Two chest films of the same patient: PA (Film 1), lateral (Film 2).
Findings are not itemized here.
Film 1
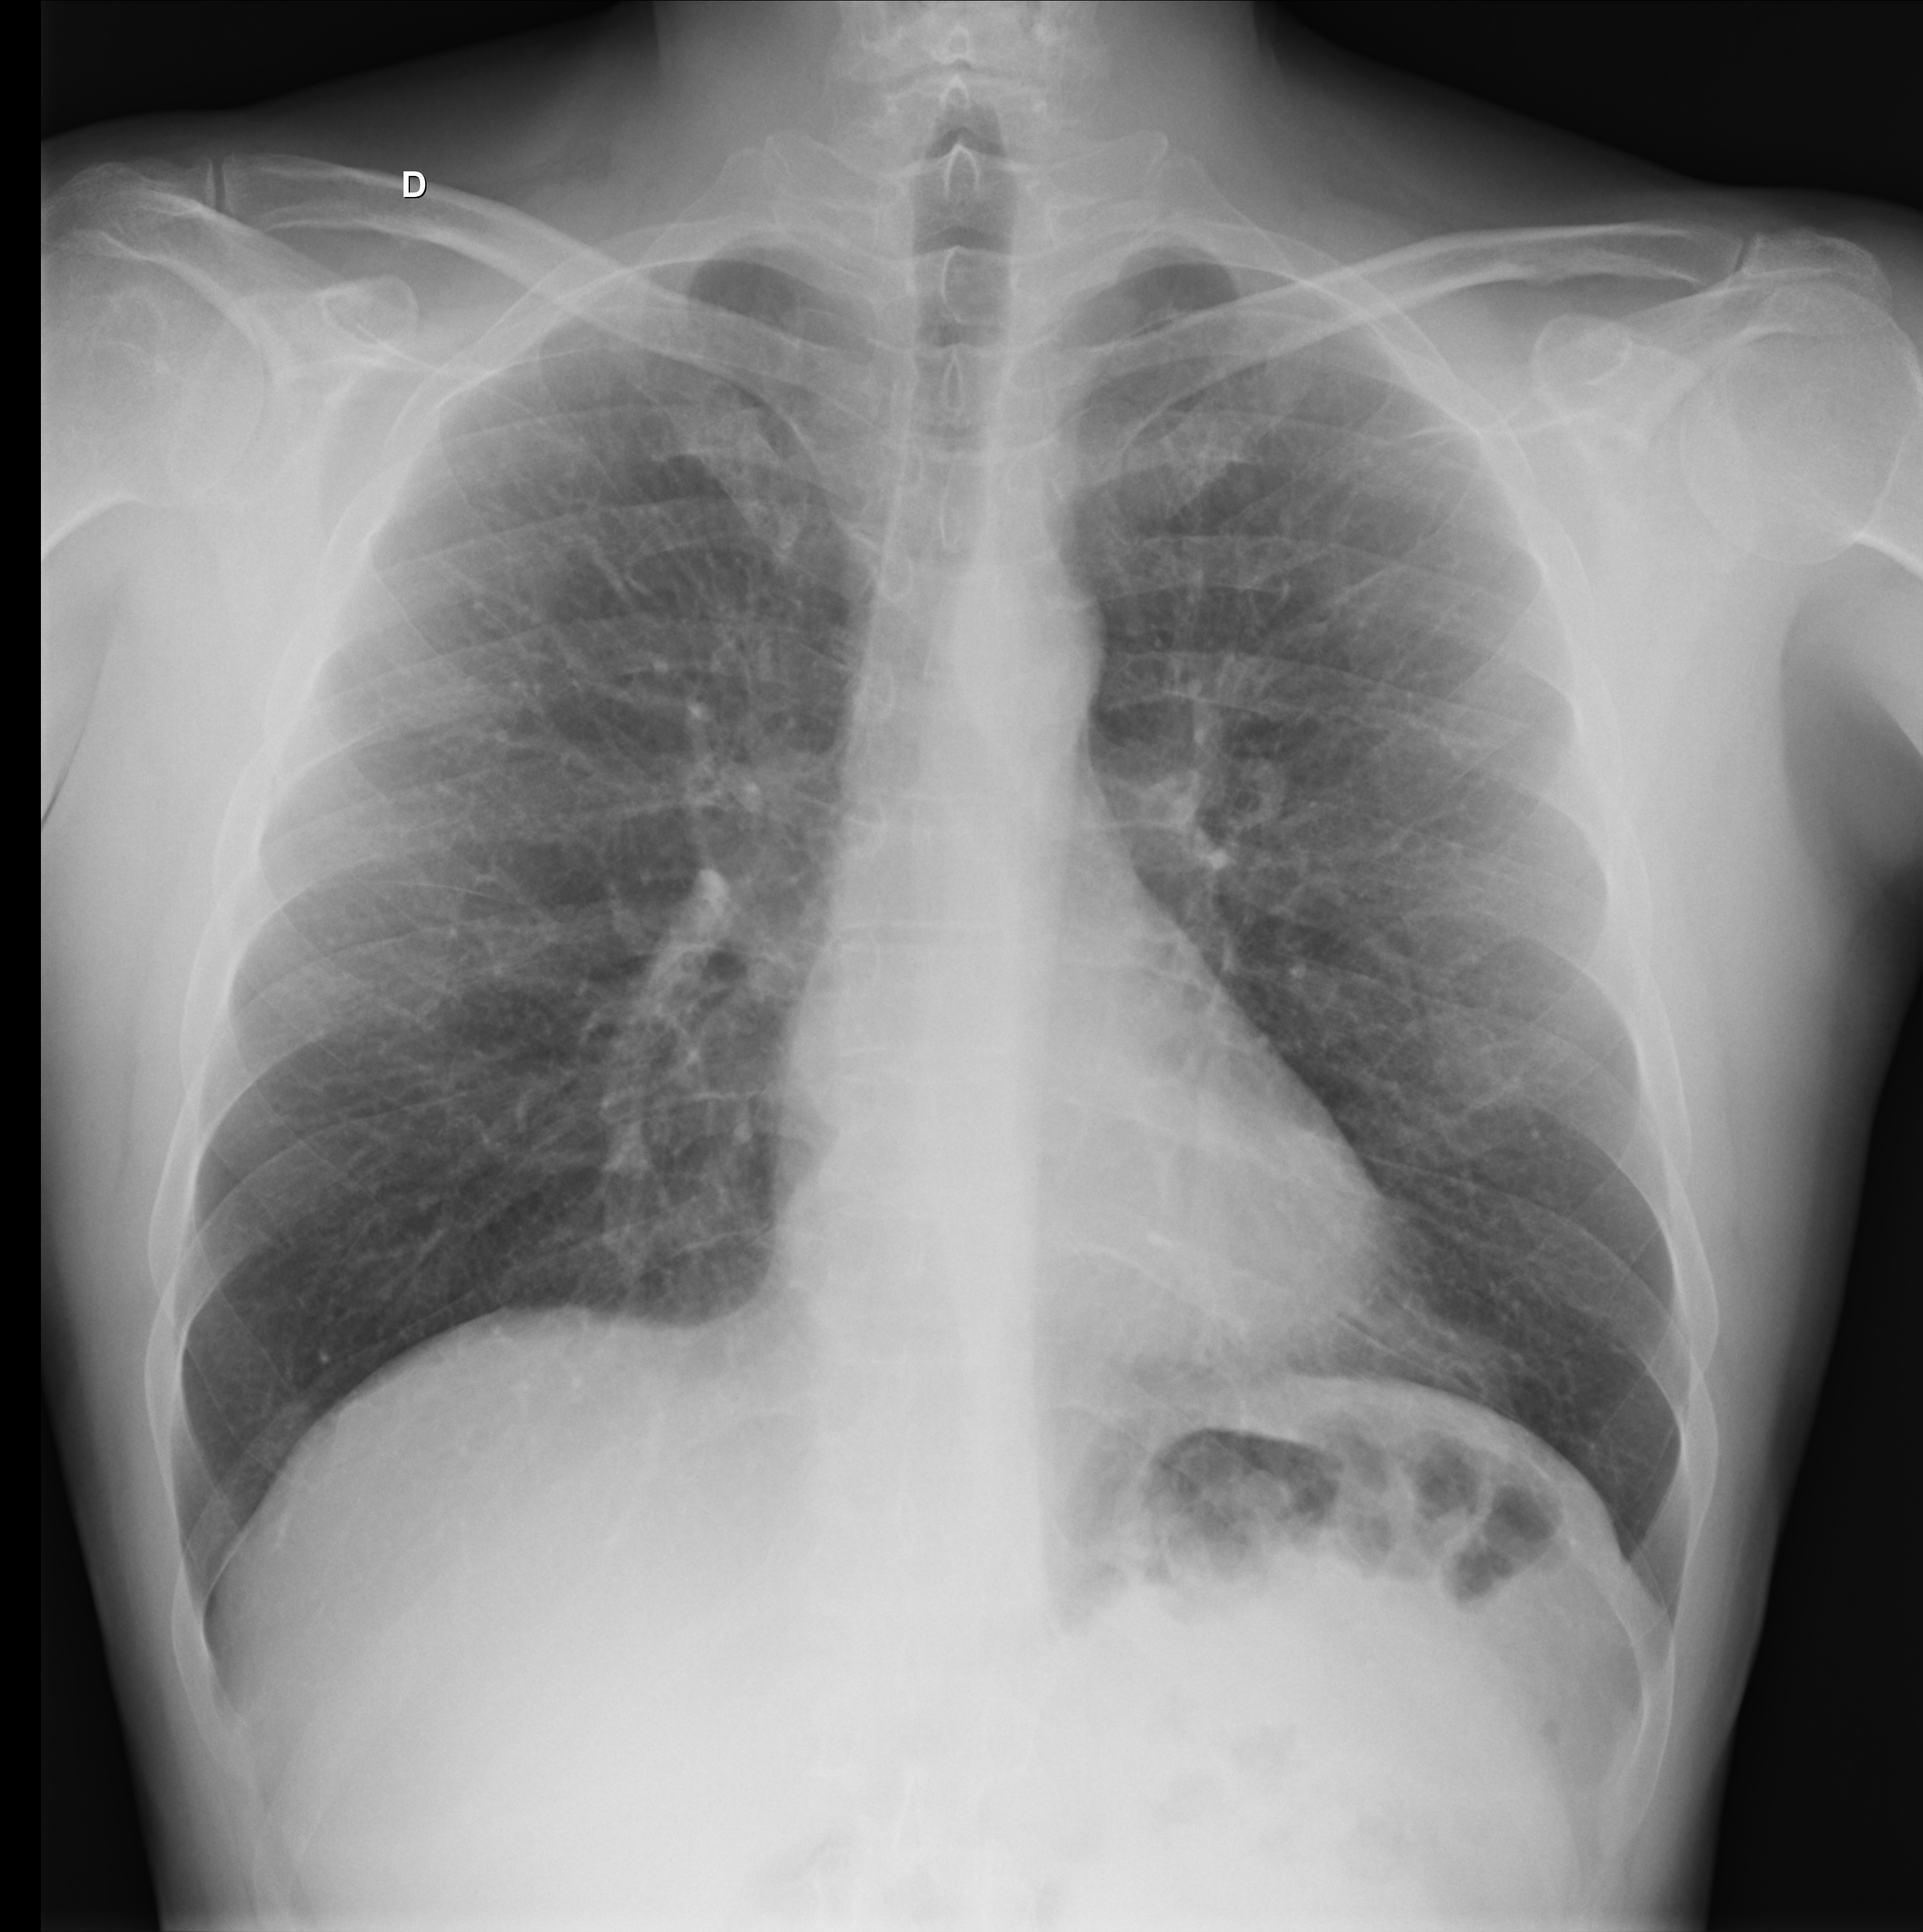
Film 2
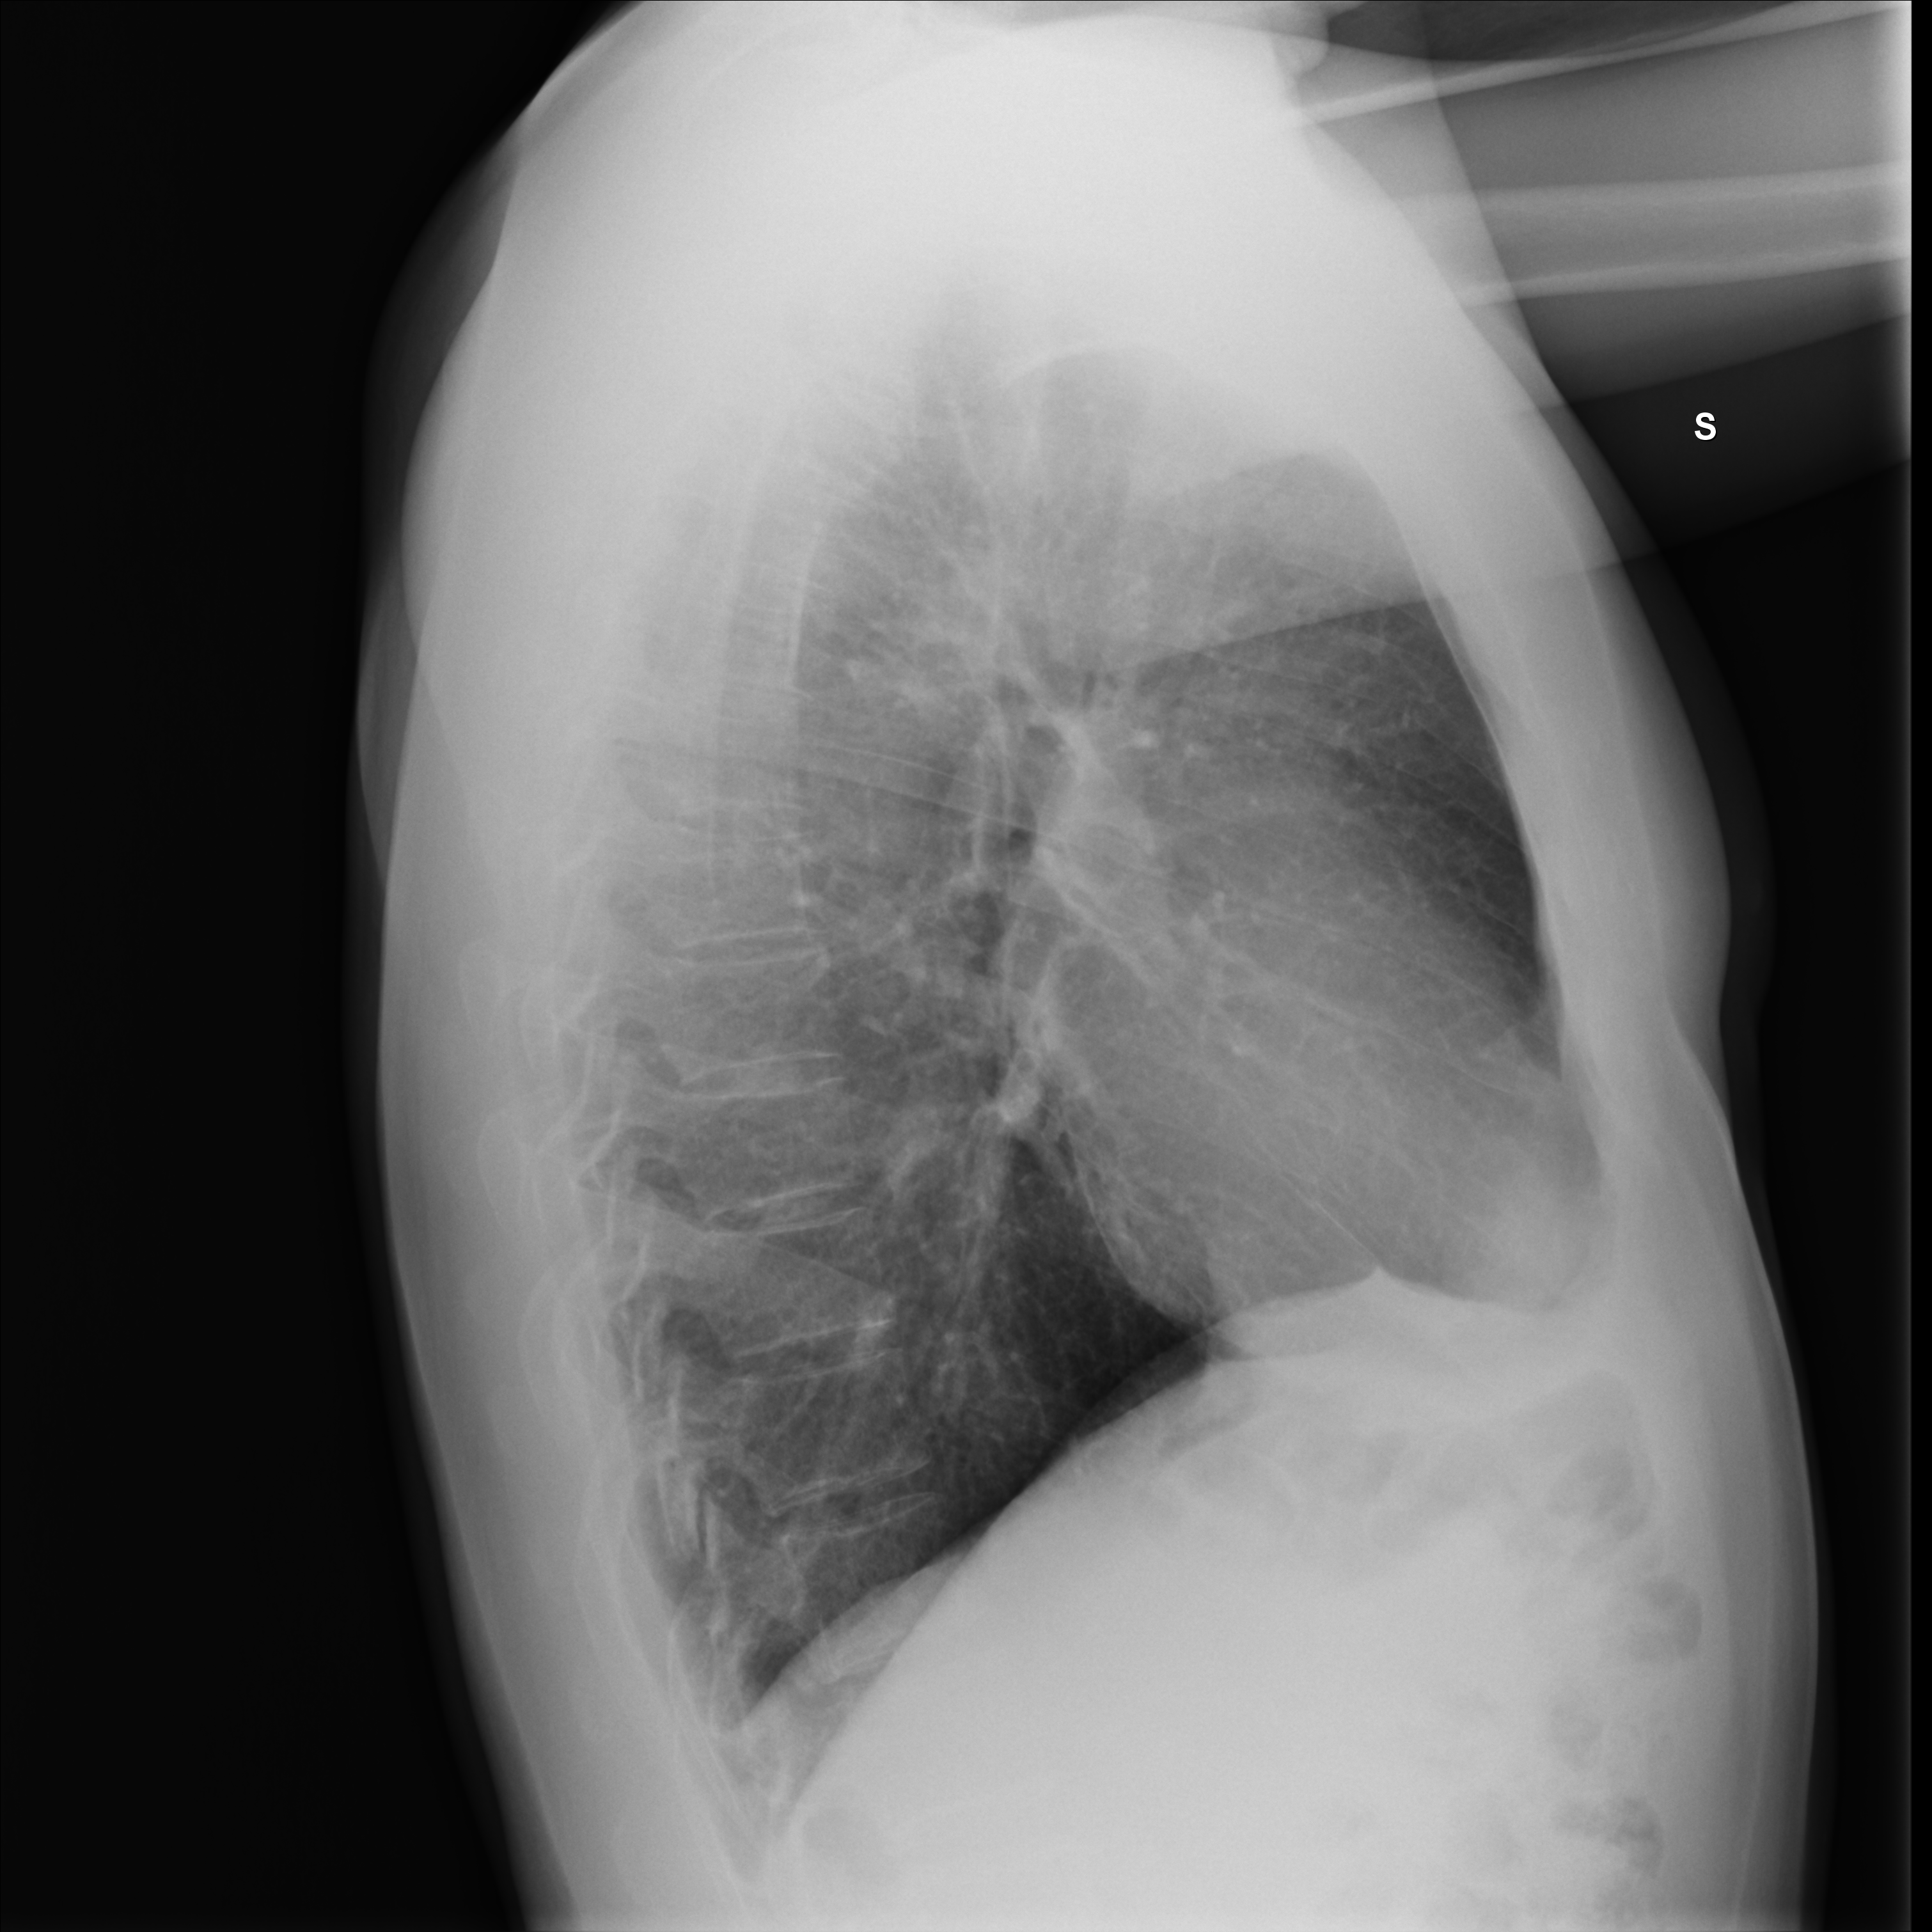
{
  "covid19_swab": "negative",
  "recorded_assessment": "no apparent lung pathology"
}